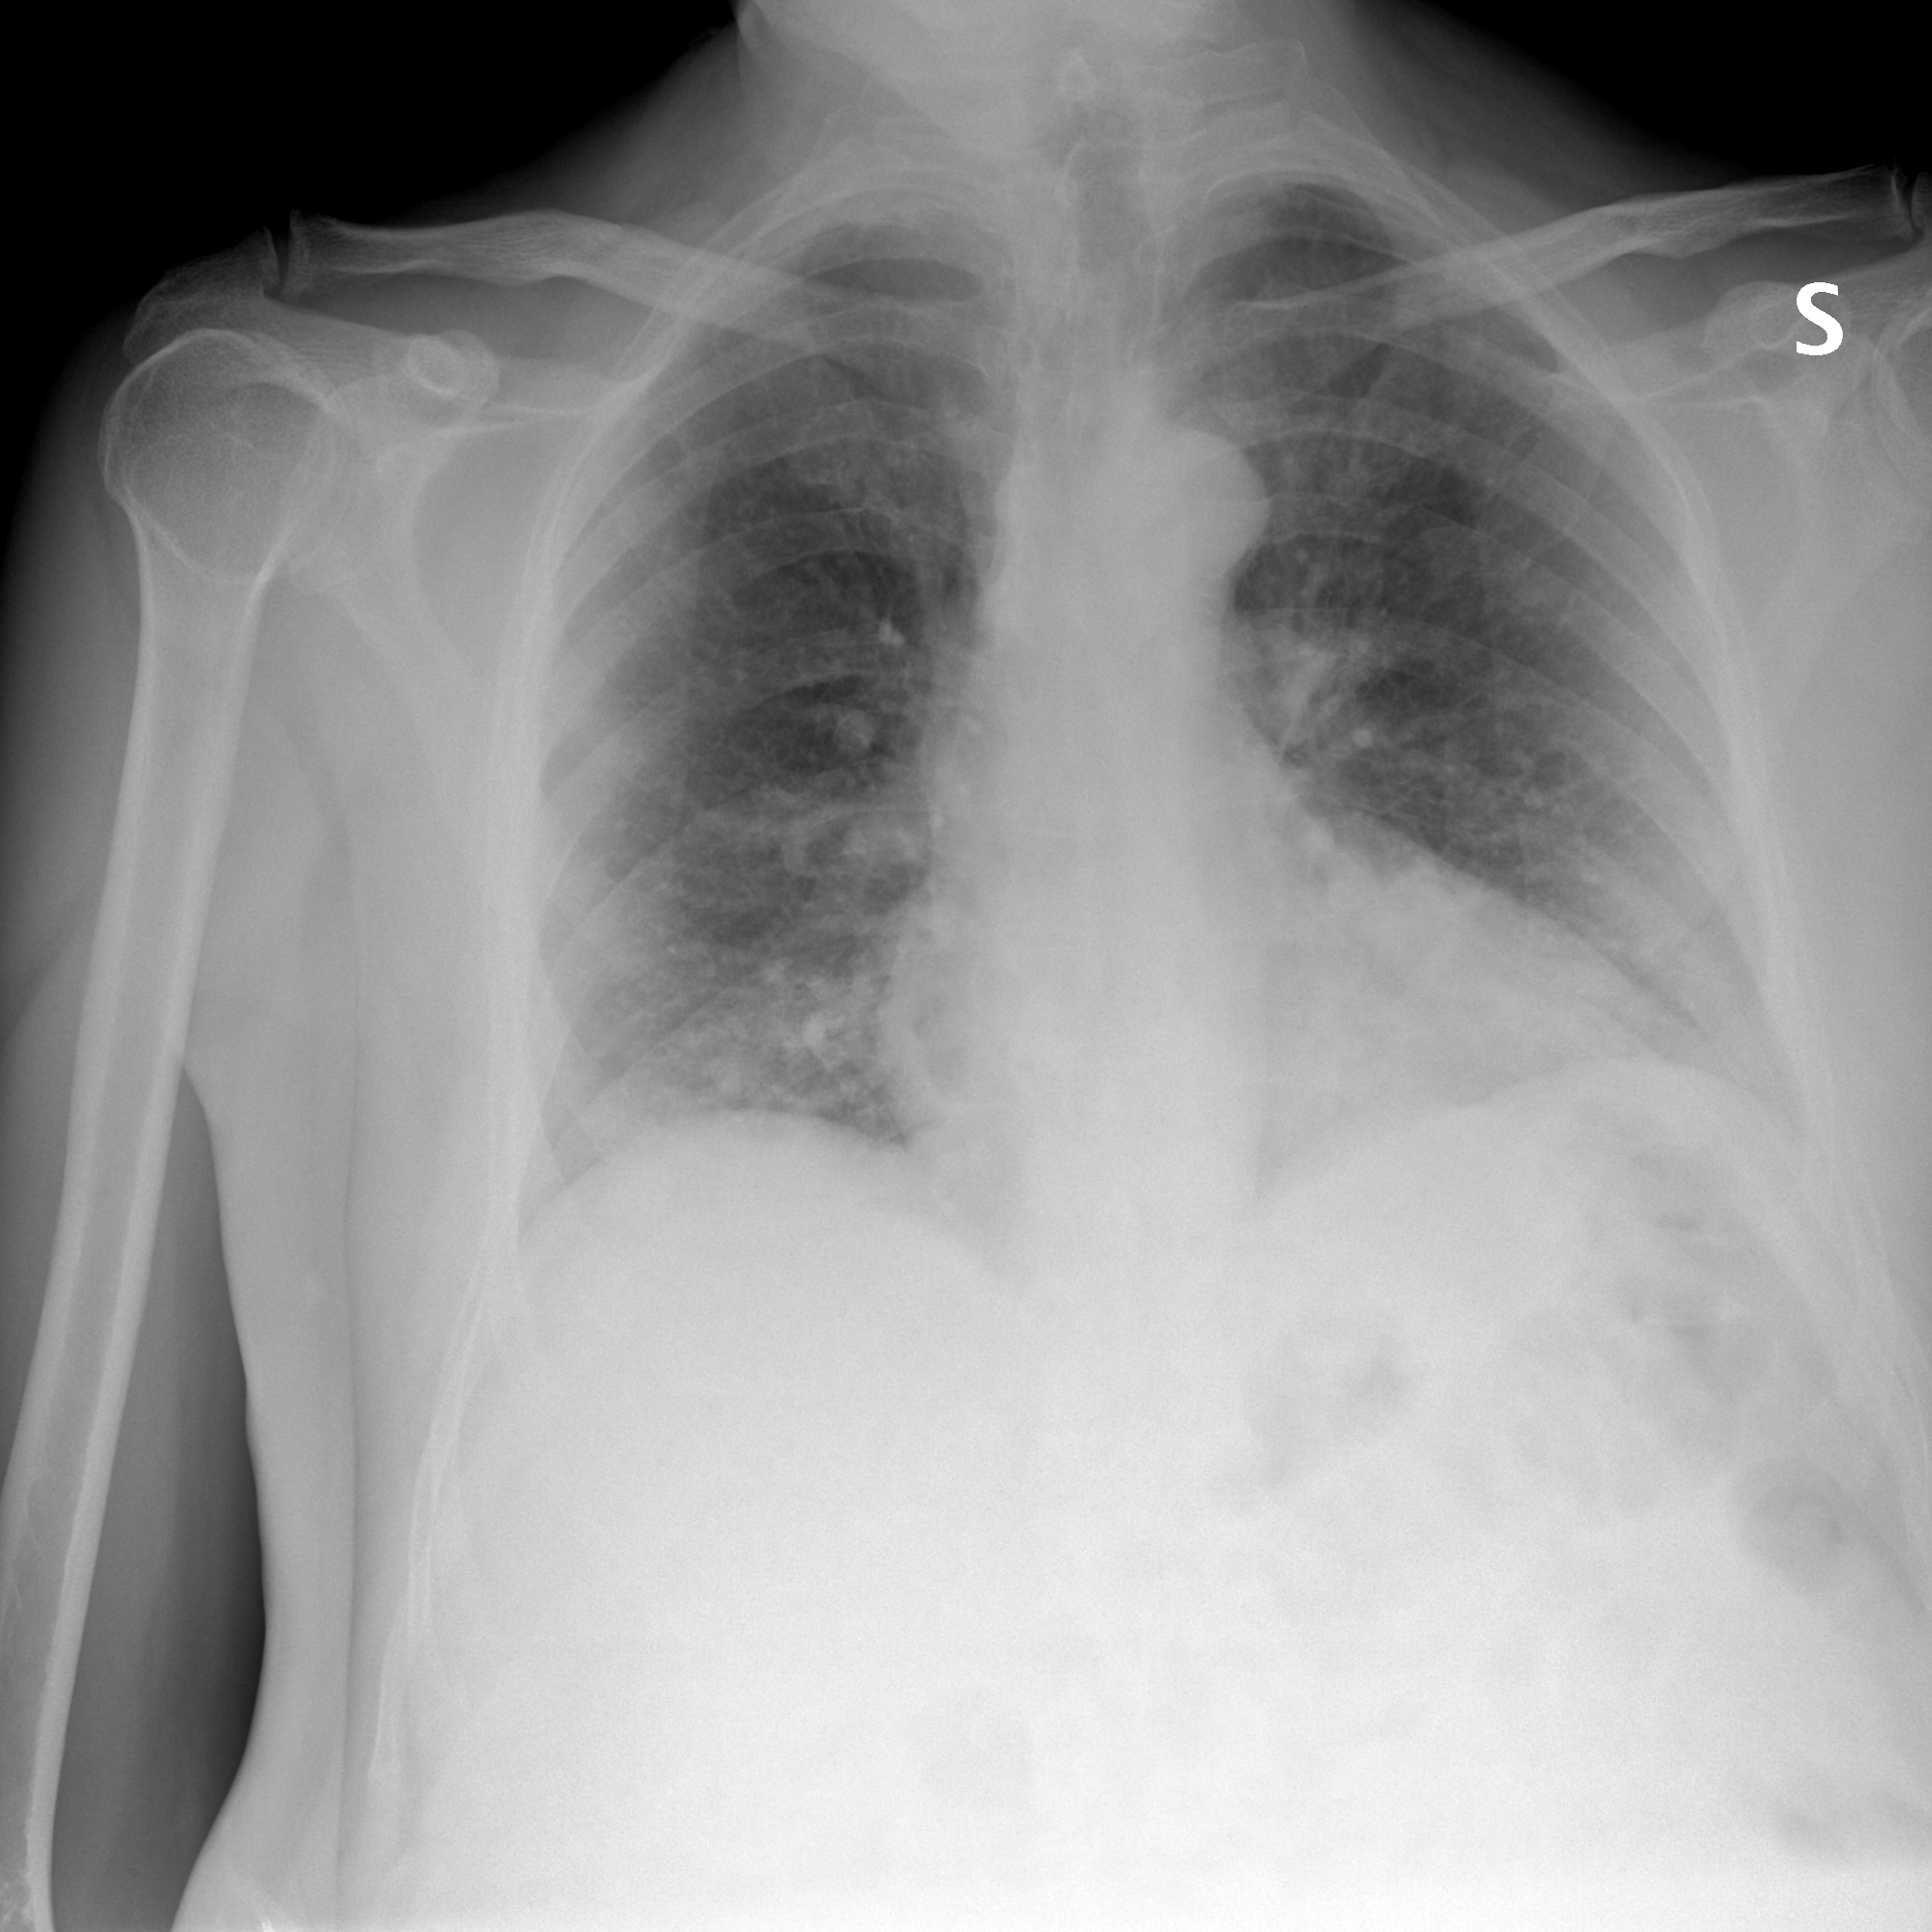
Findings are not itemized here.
Chest radiograph, anteroposterior (AP) view.
COVID-19 swab result:
Positive.